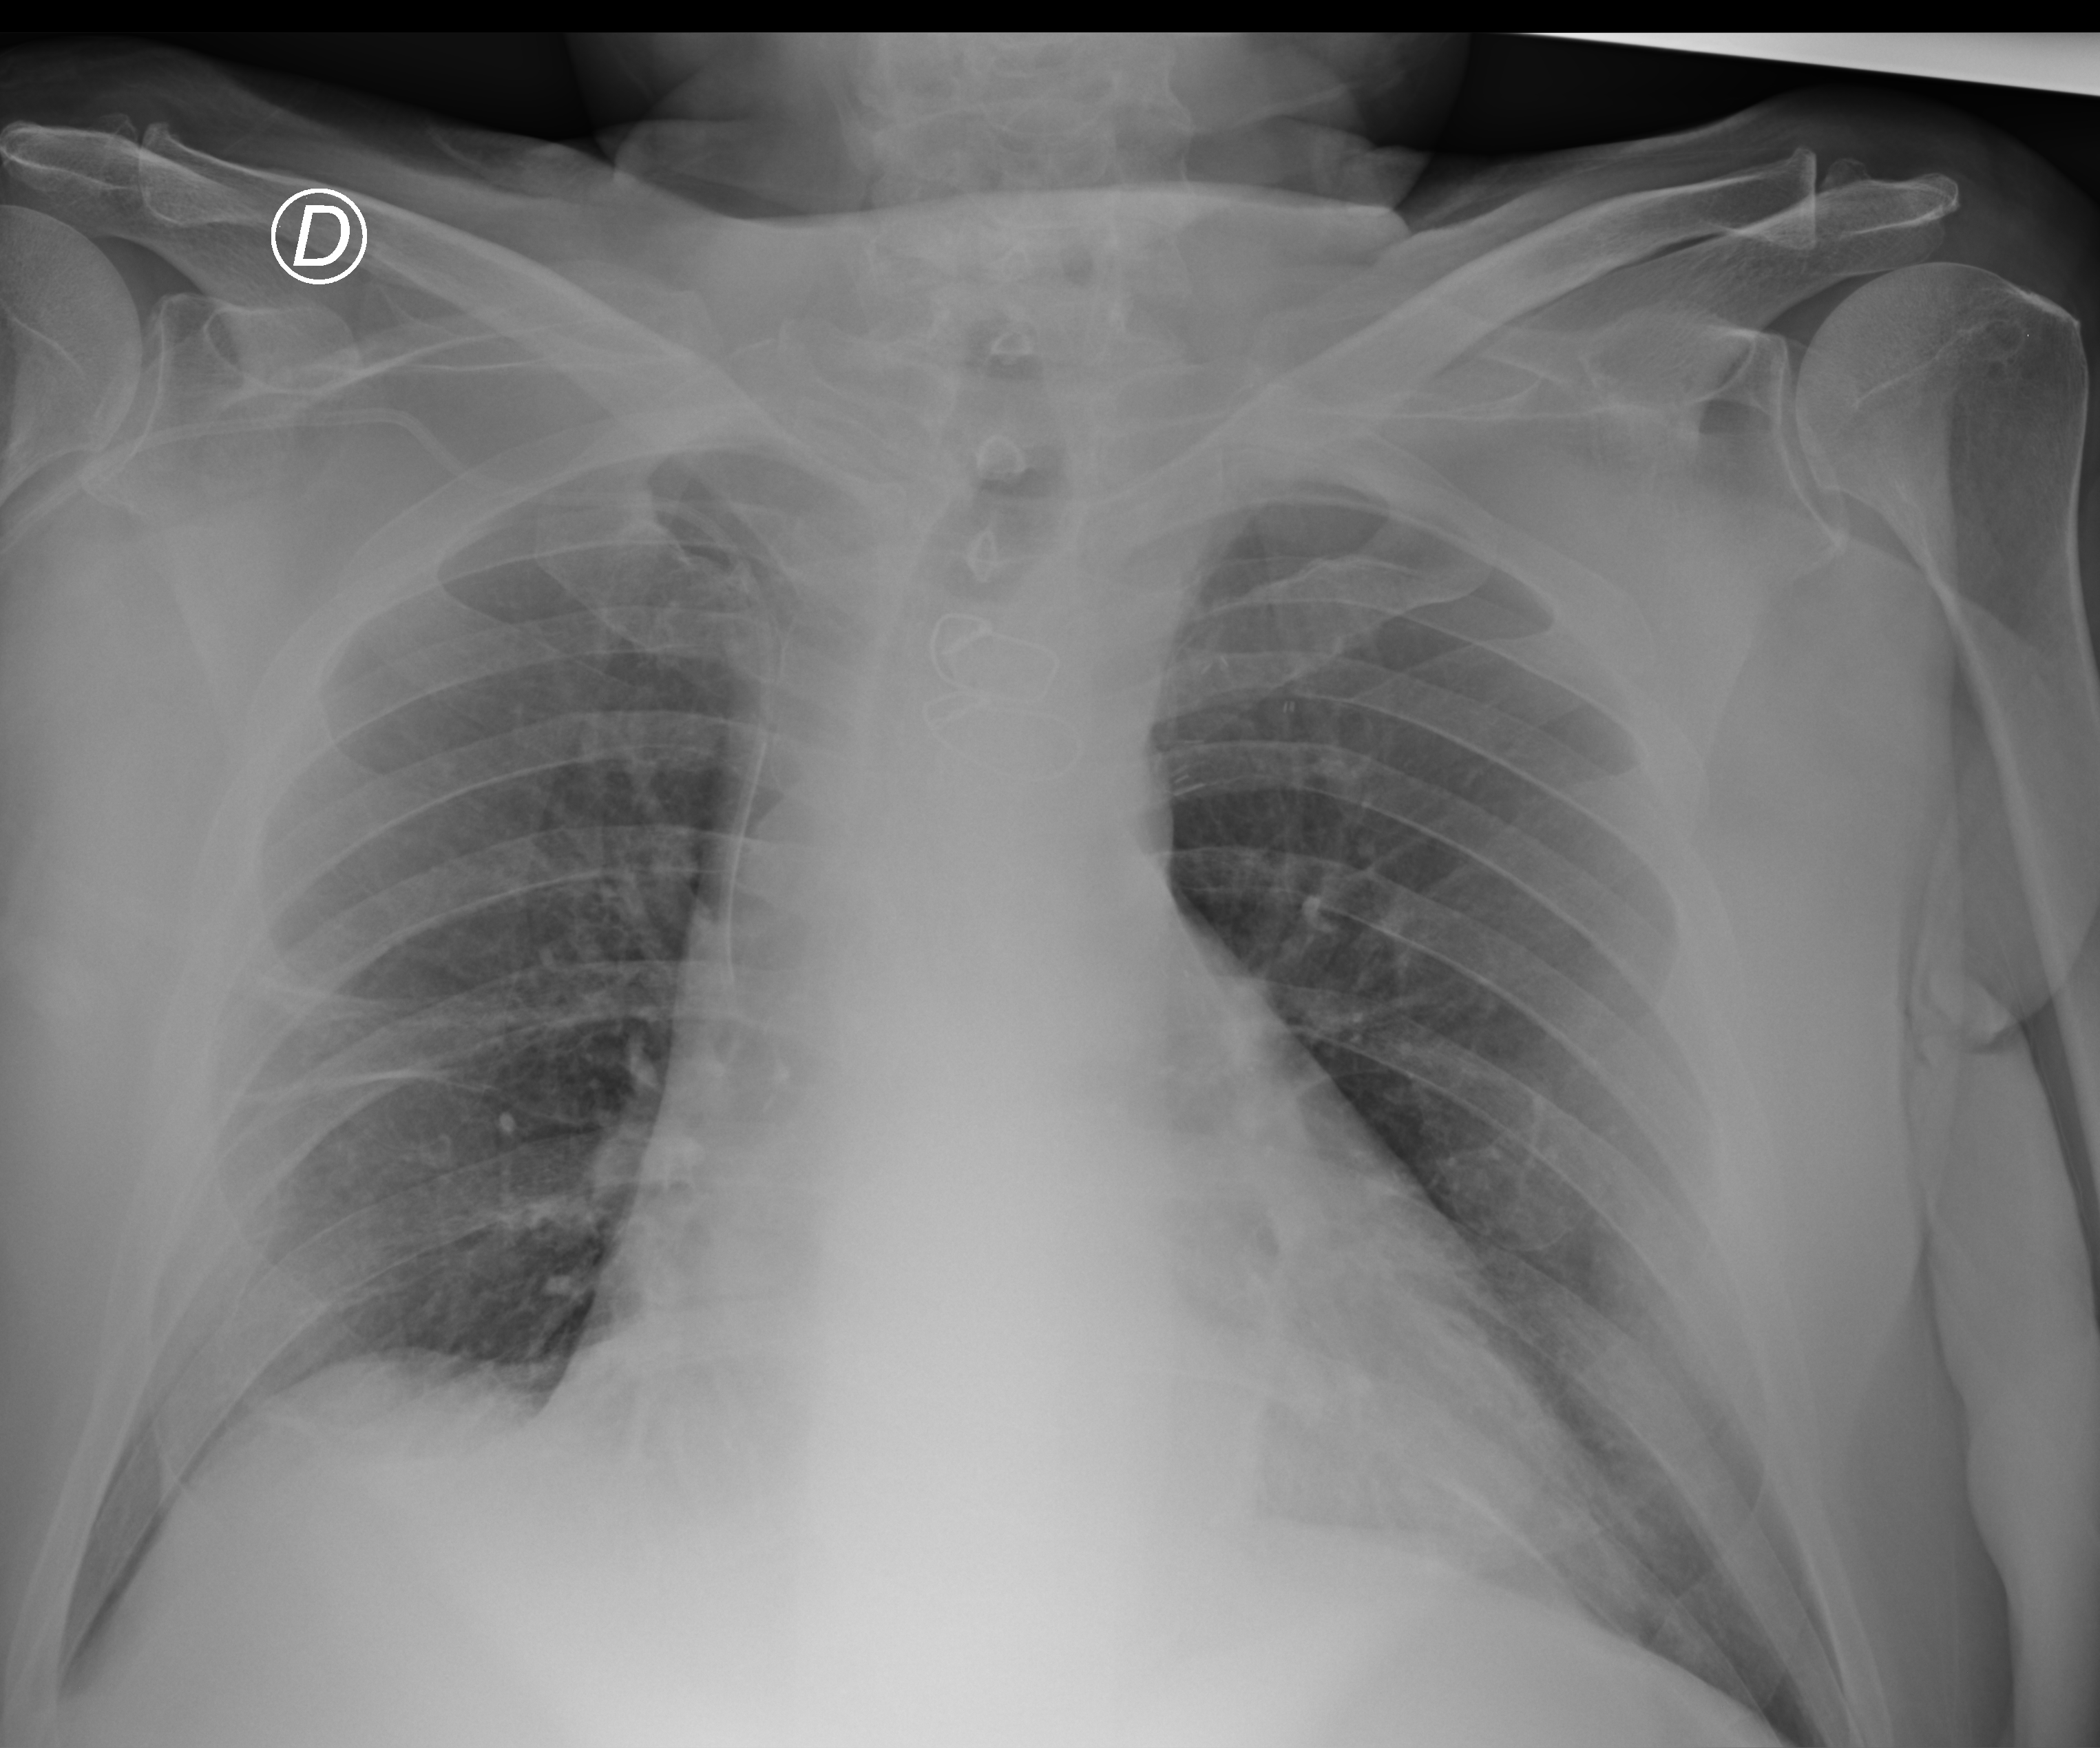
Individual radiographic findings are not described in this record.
Chest X-ray, AP projection.
The patient's COVID-19 swab test came back positive.